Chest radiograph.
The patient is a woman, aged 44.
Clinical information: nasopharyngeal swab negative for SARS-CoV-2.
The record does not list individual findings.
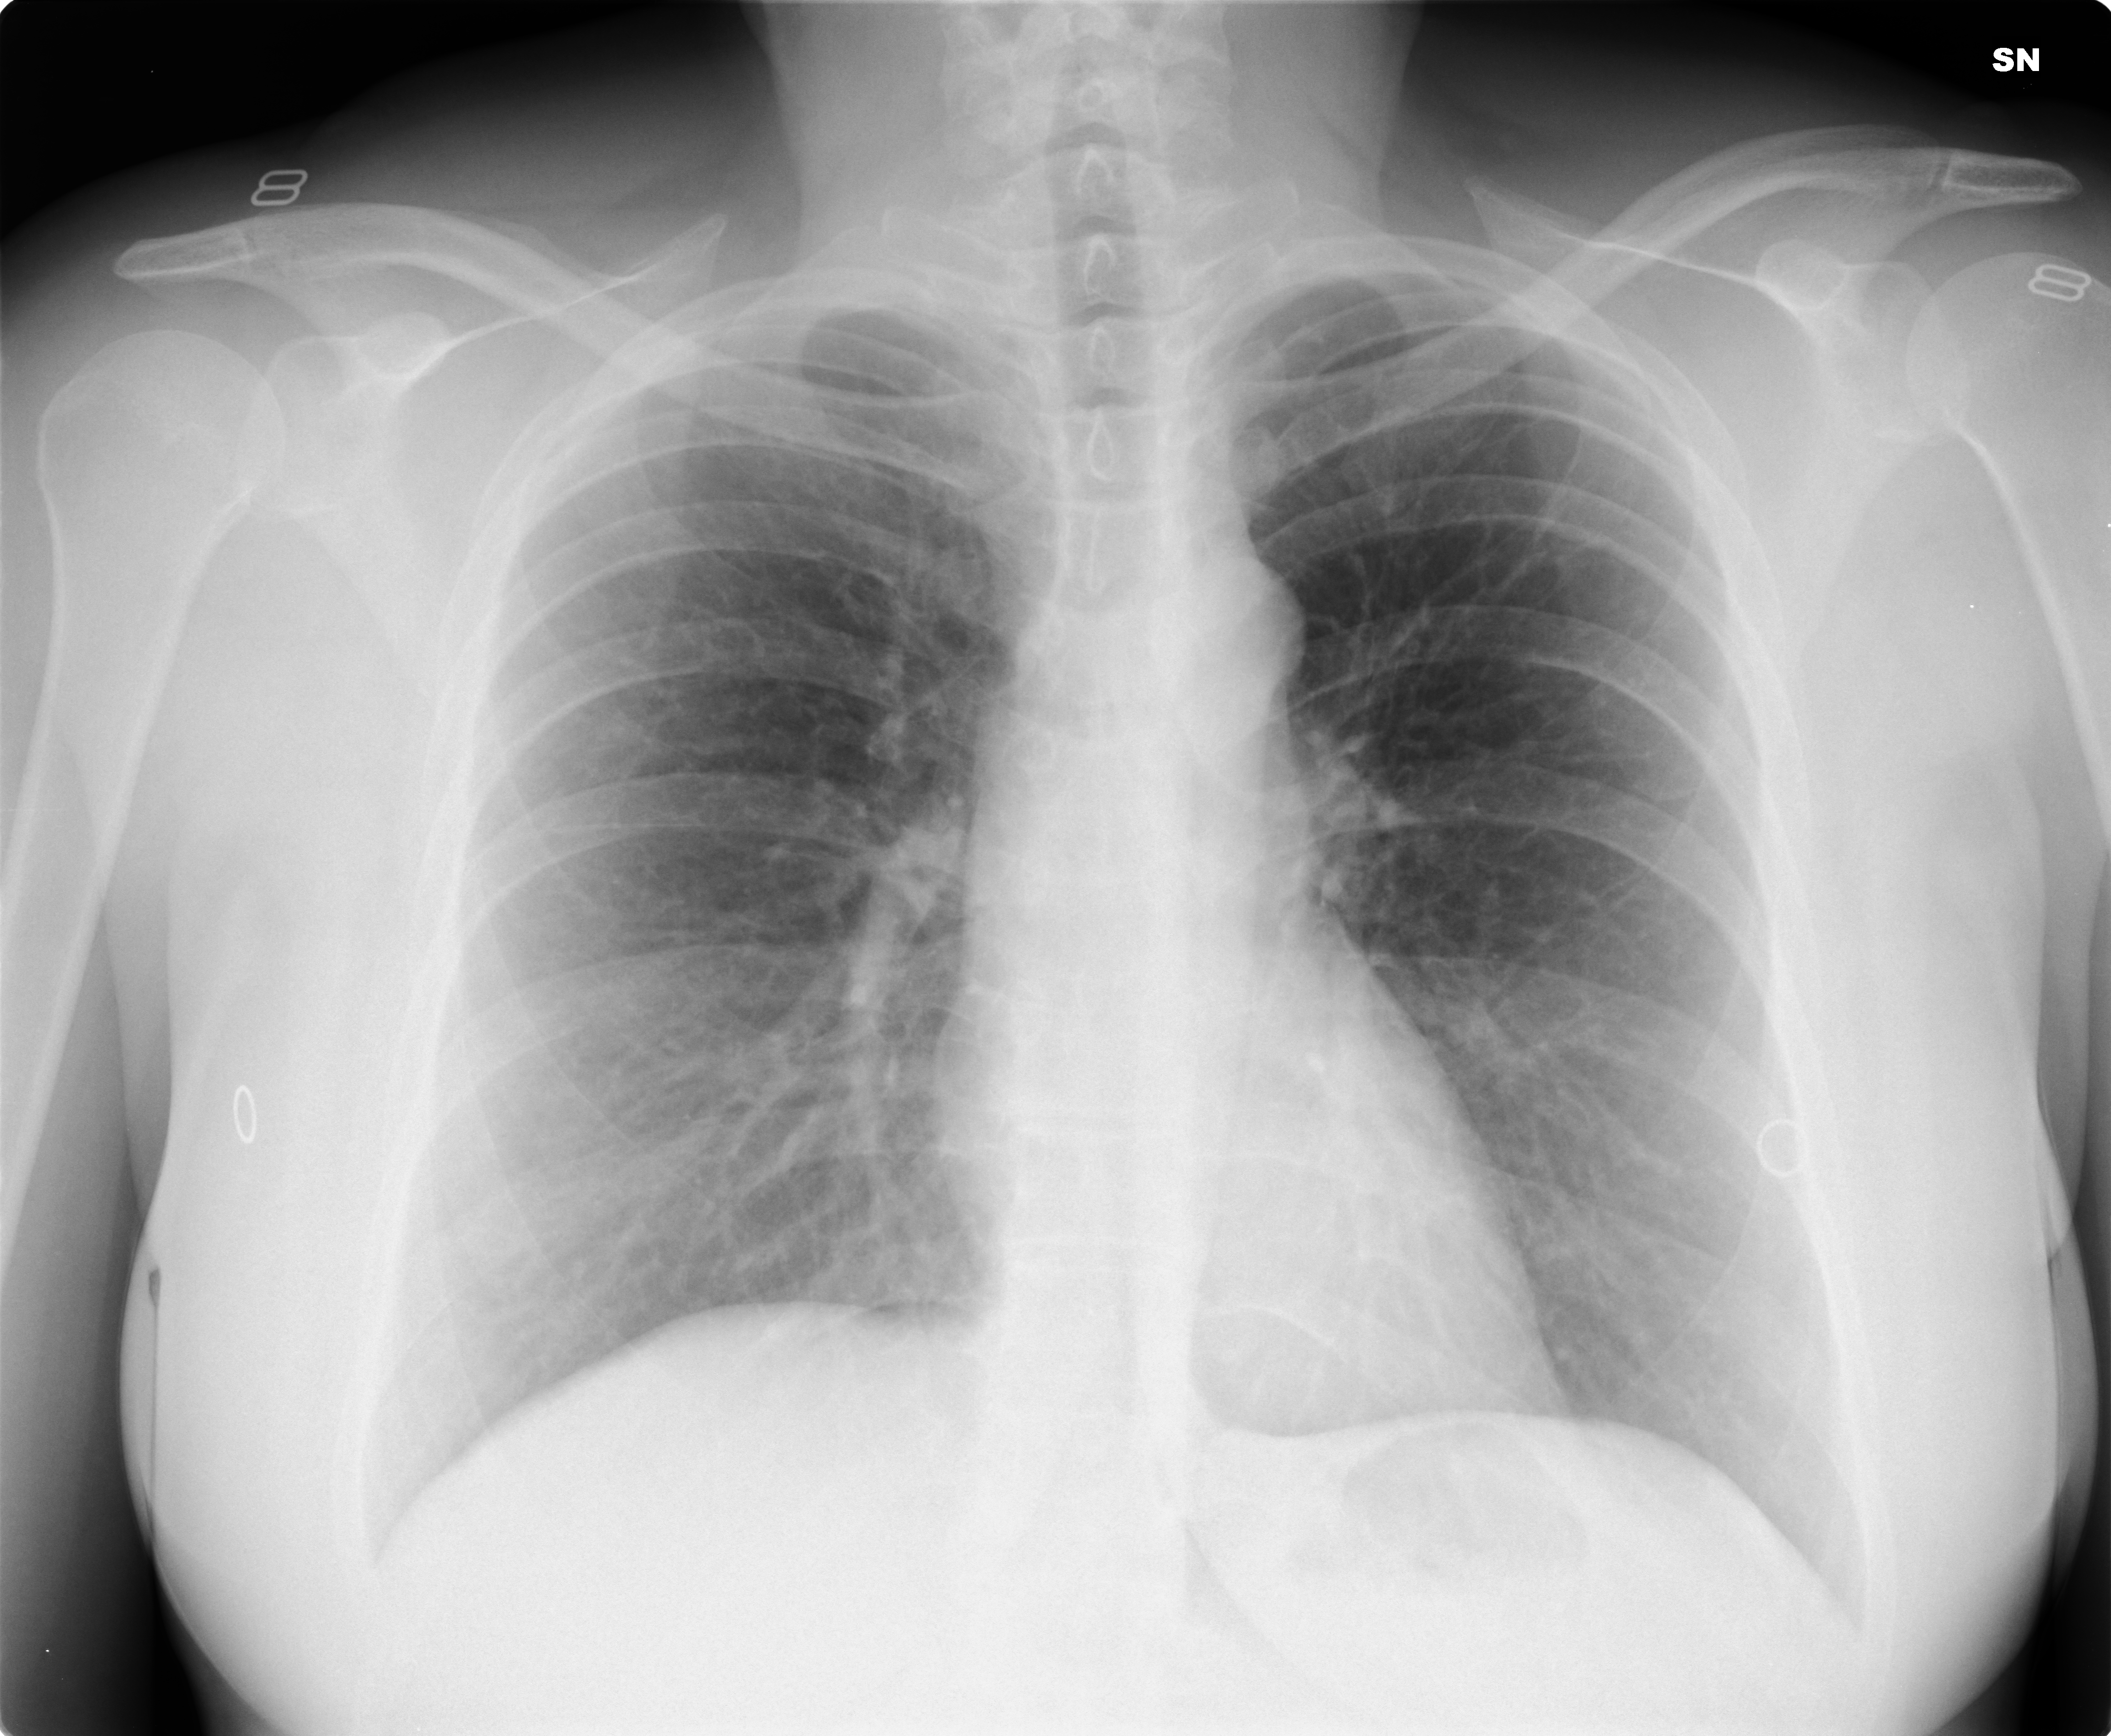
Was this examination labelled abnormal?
No. The radiologists saw no apparent lung abnormality.